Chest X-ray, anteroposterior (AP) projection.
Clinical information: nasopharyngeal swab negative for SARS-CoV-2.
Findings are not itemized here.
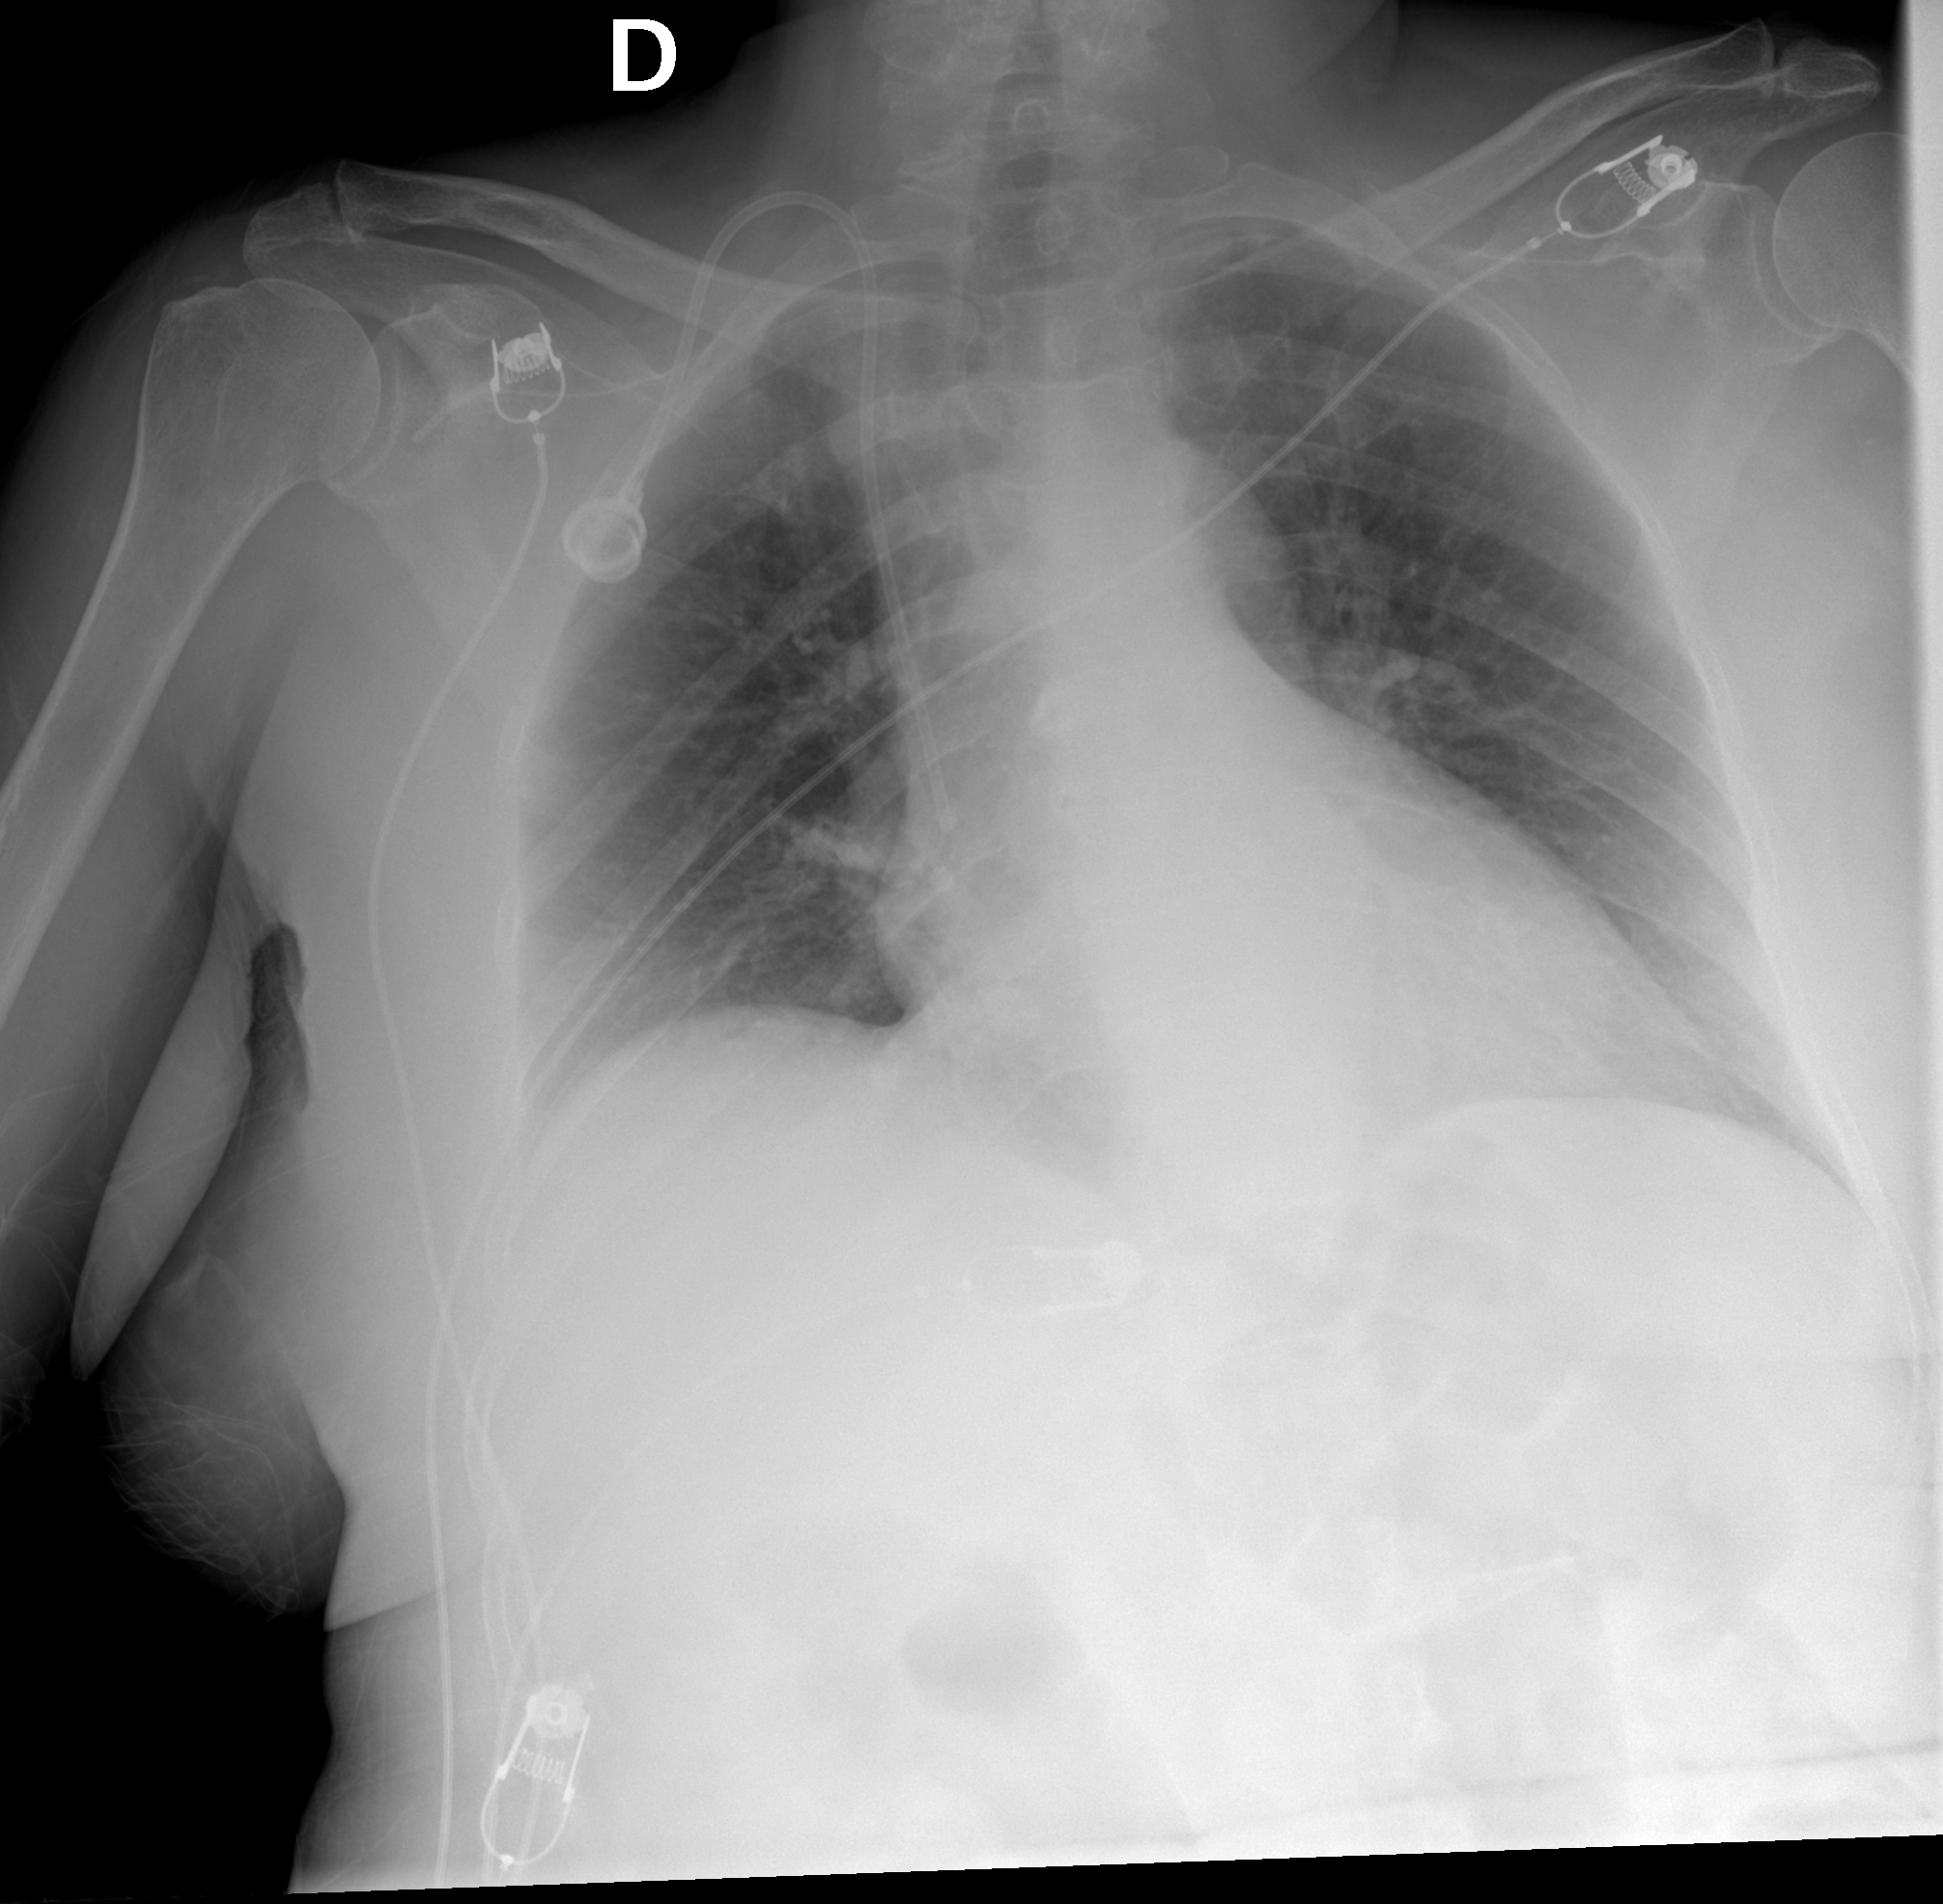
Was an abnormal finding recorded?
Yes. The examination was classed as showing a radiological finding.